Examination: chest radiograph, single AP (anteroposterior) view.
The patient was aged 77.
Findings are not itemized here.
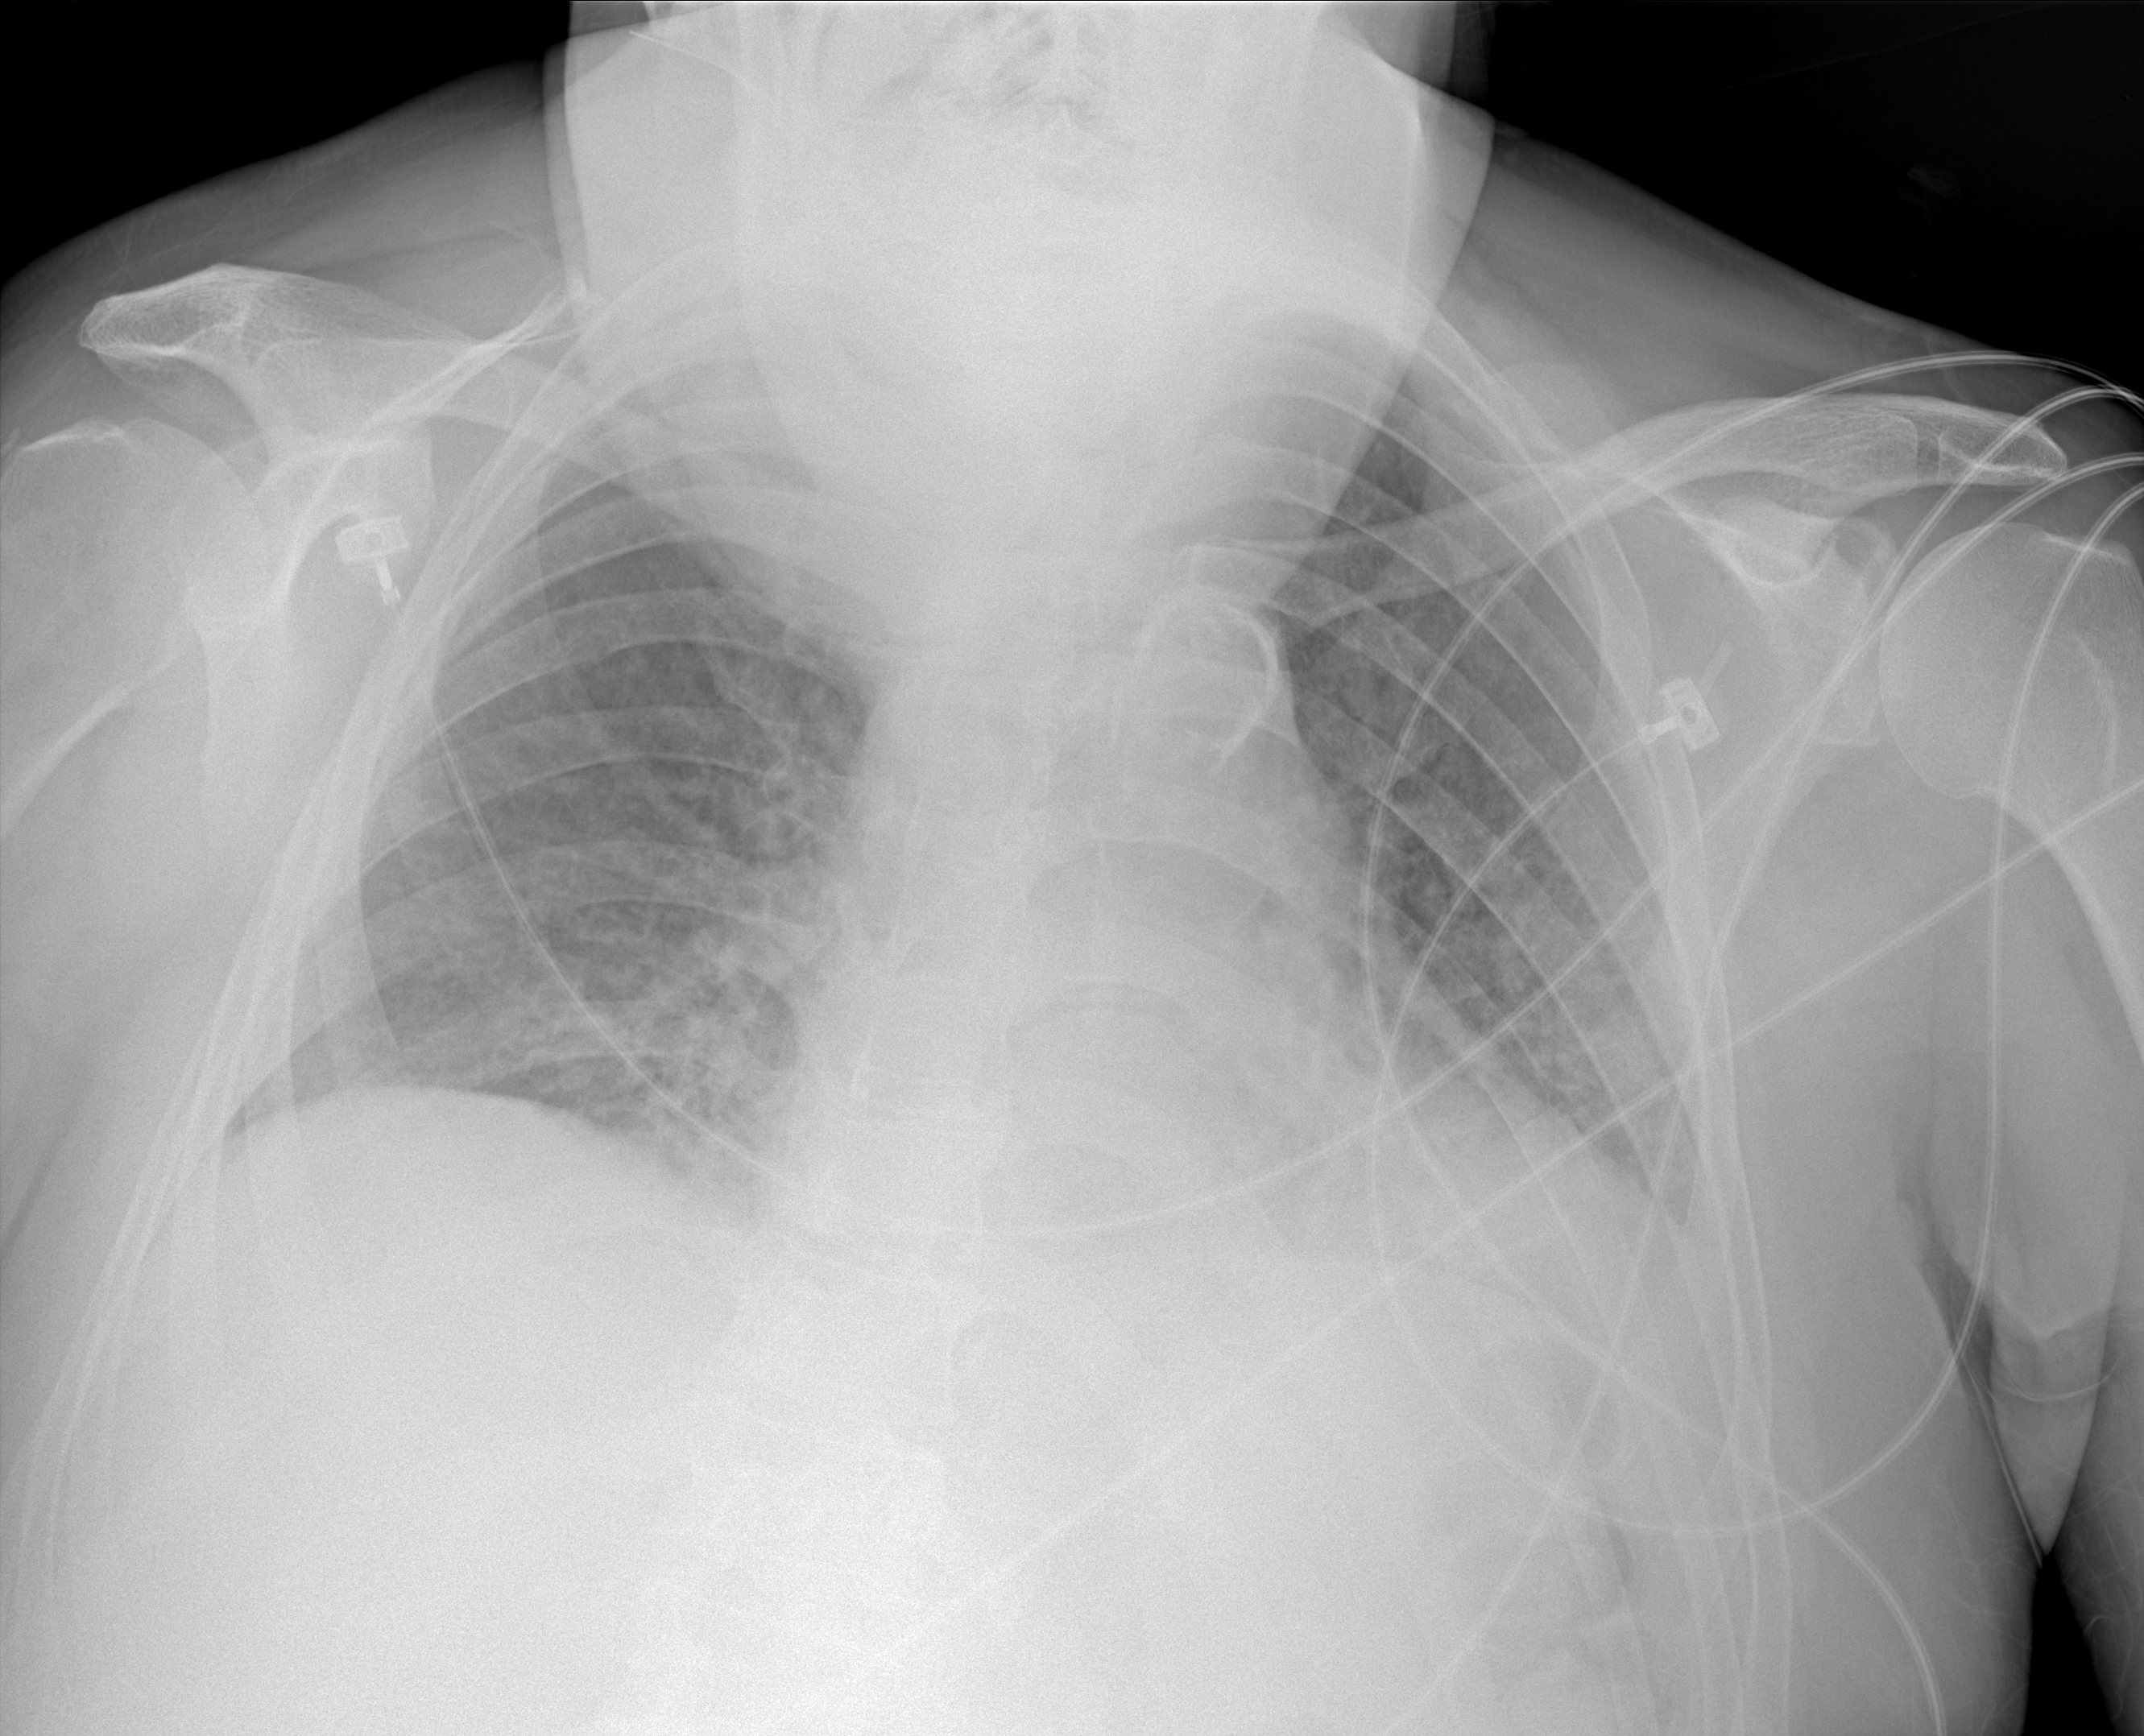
Sex: male
COVID-19 swab: positive